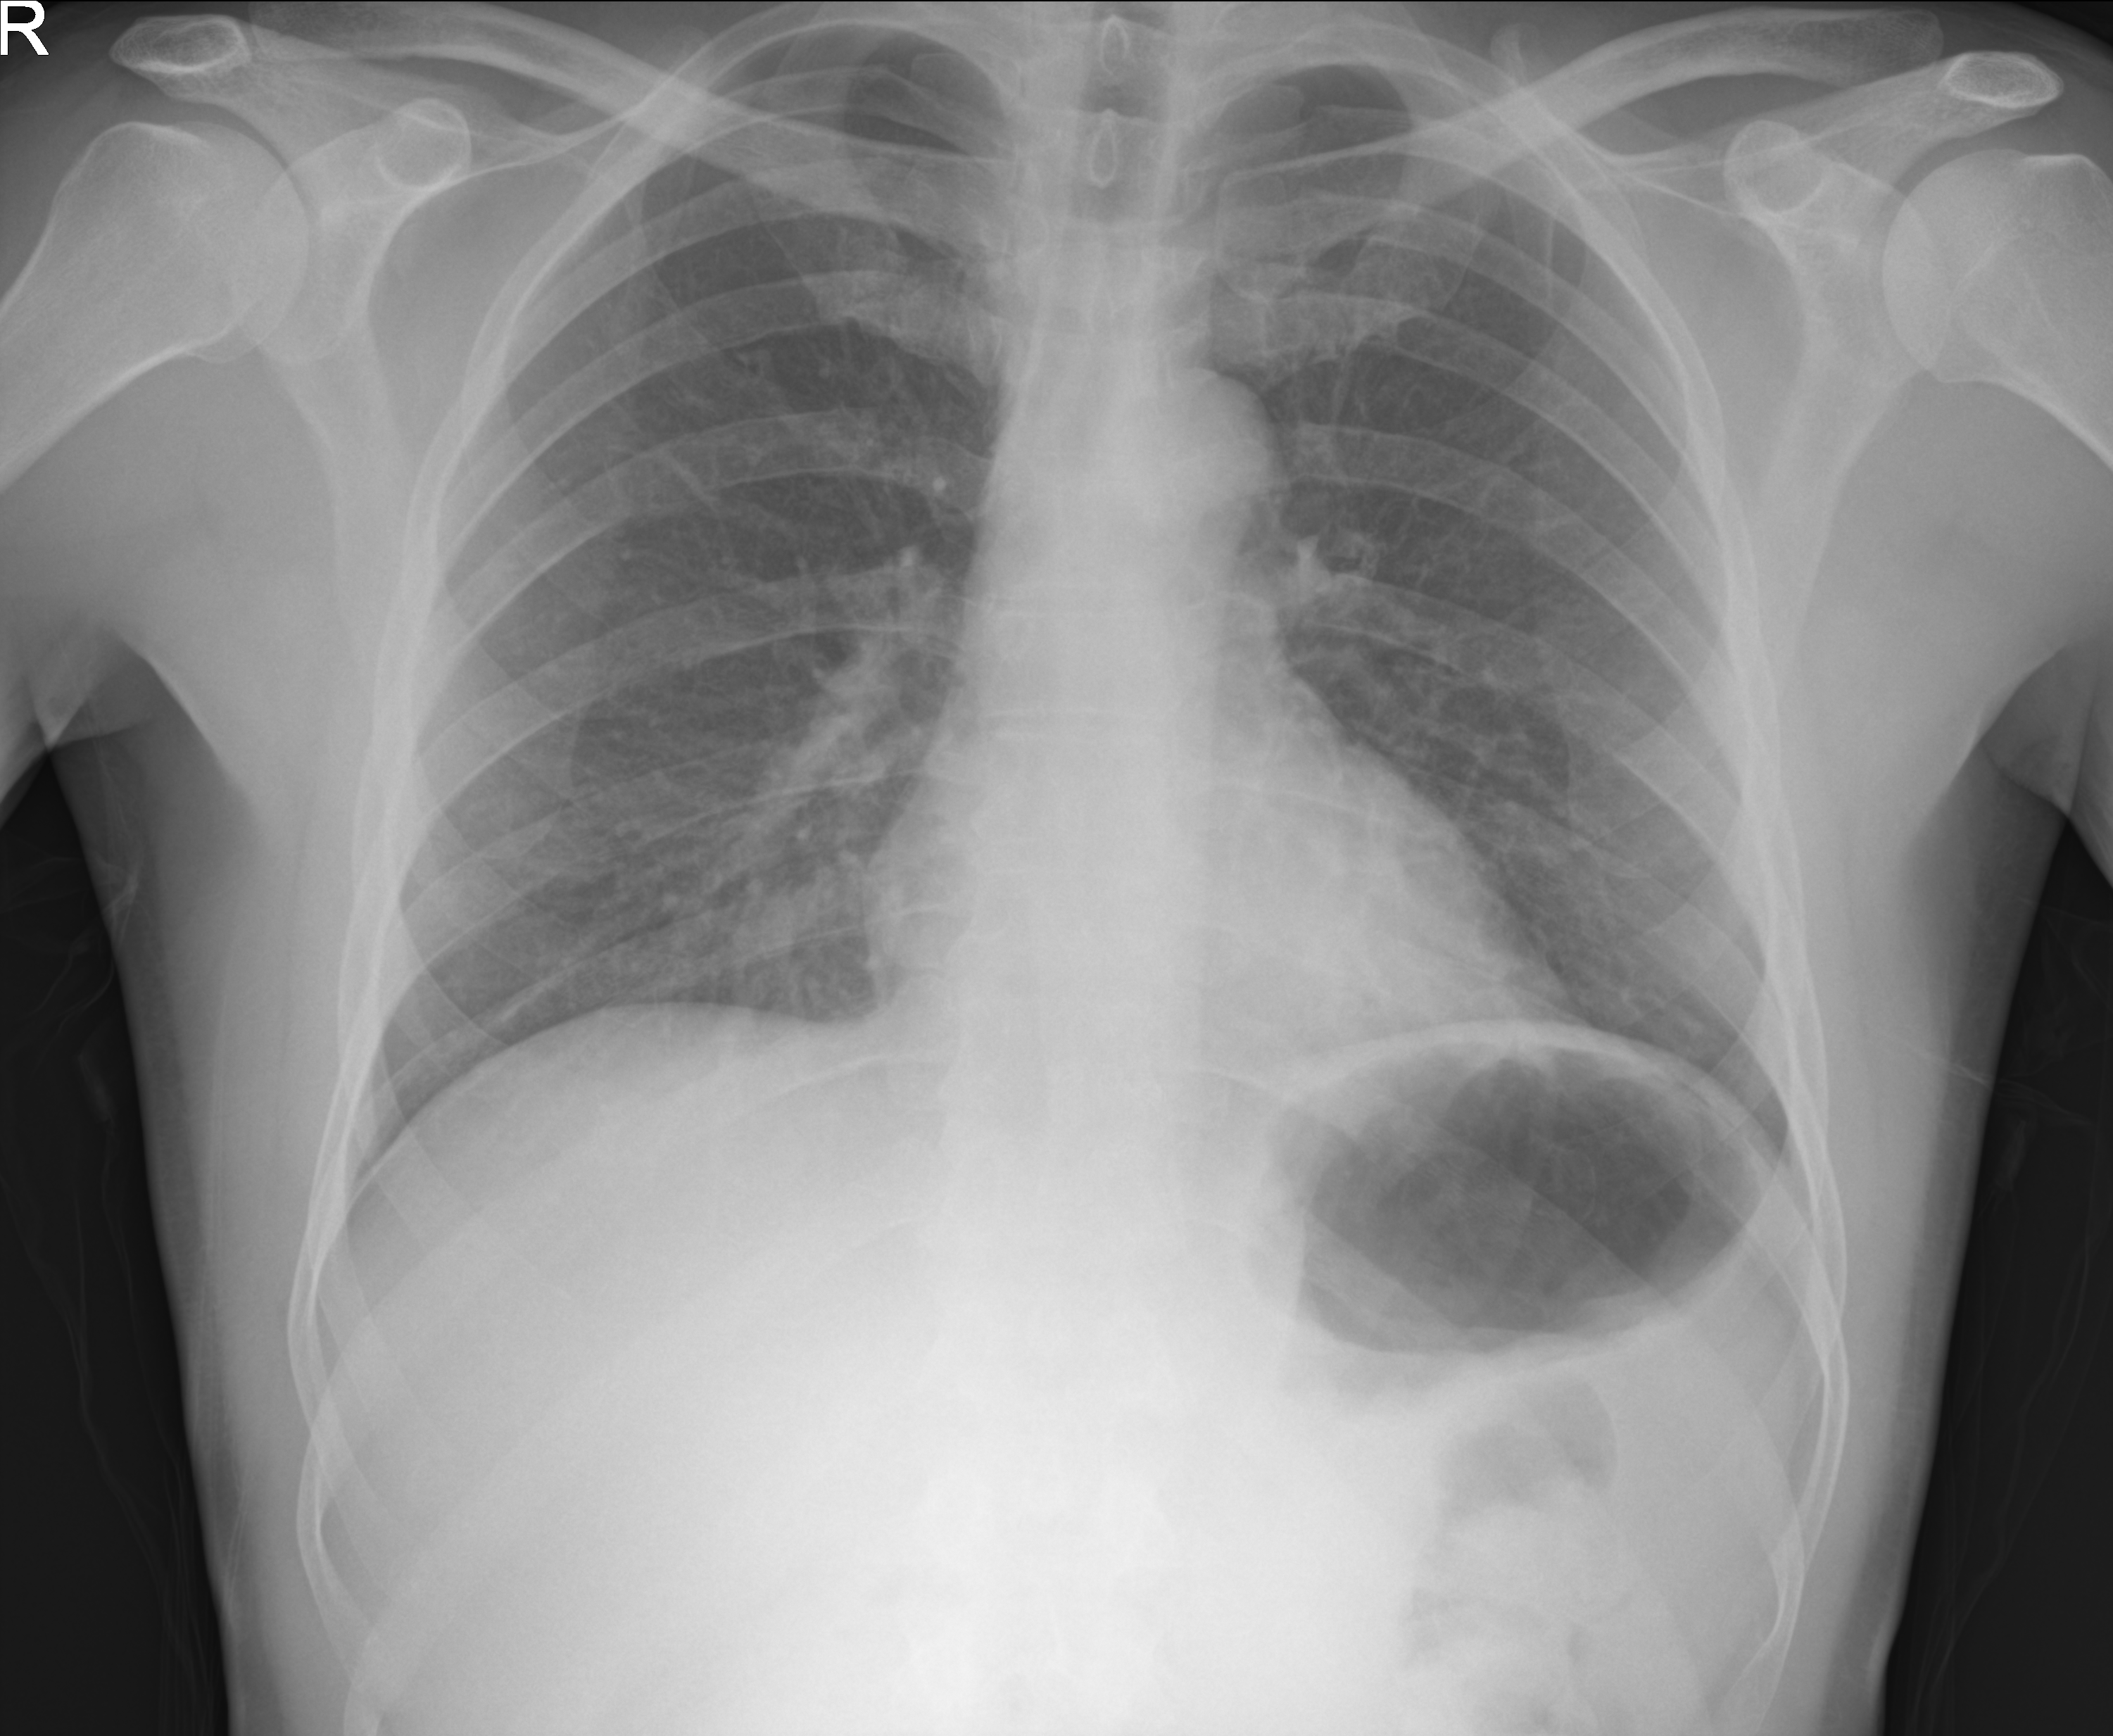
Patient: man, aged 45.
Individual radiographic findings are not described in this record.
Chest X-ray (CXR).
COVID-19 swab result:
Negative (virus not detected).